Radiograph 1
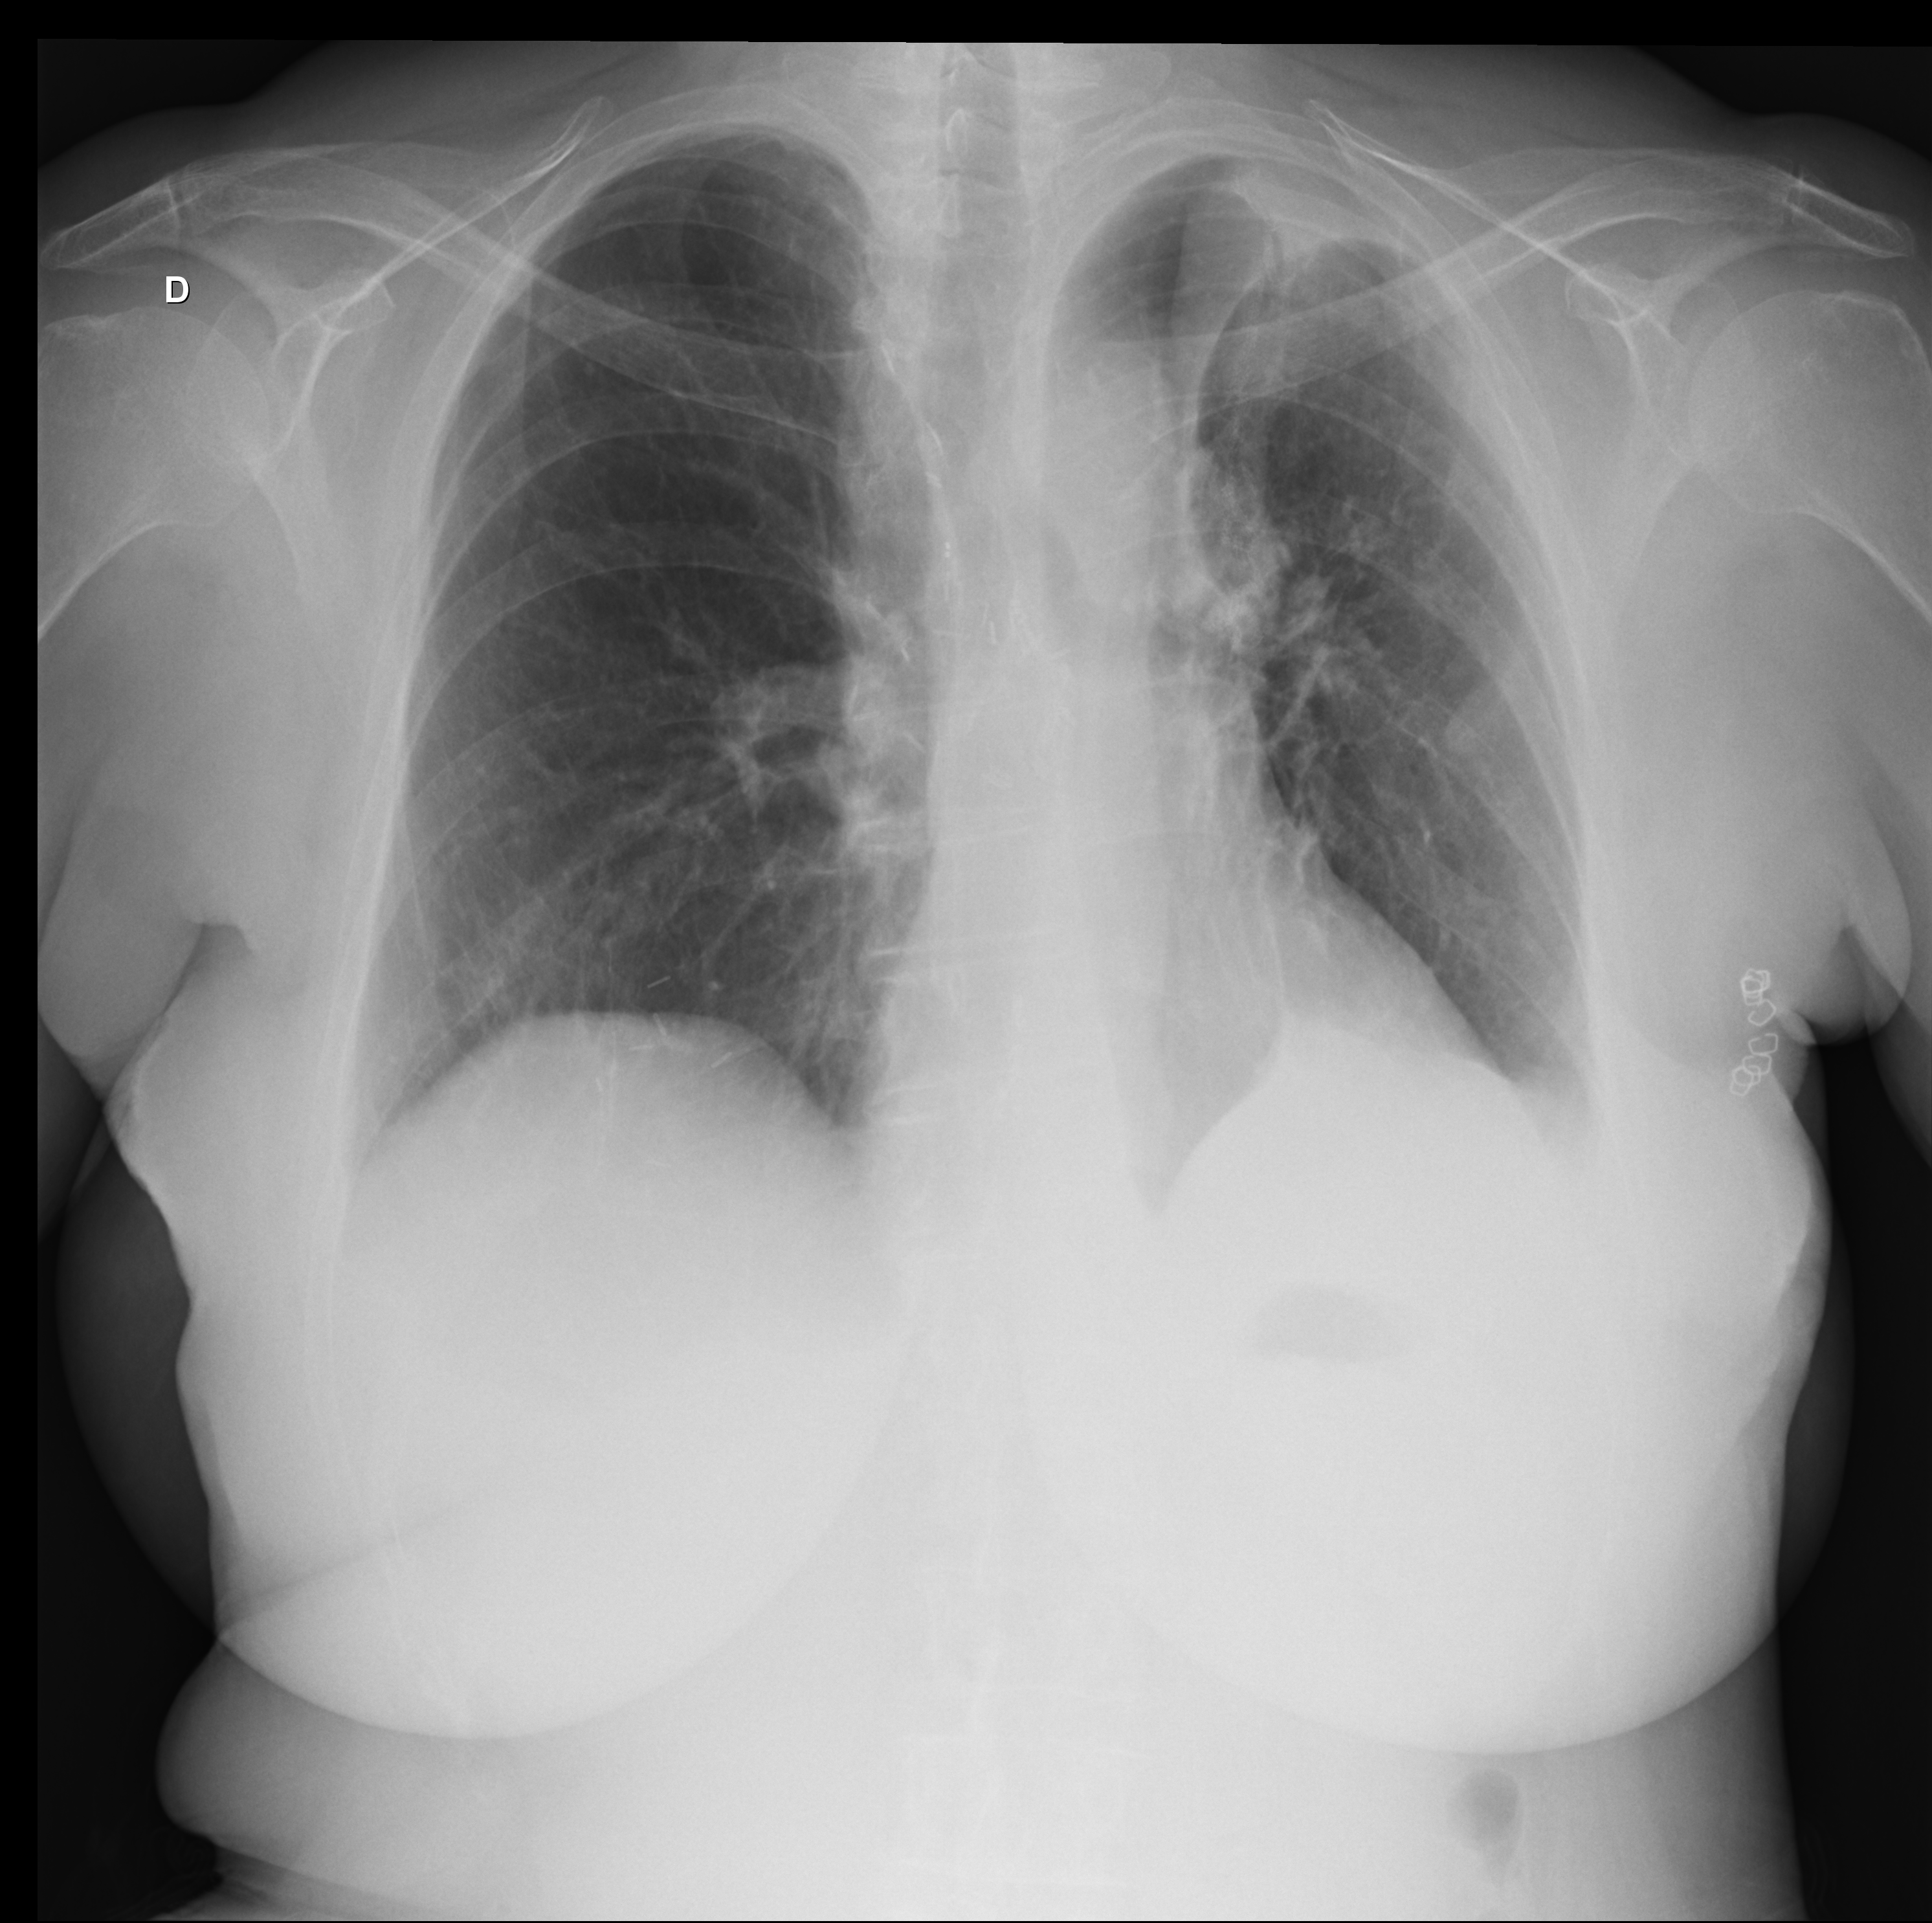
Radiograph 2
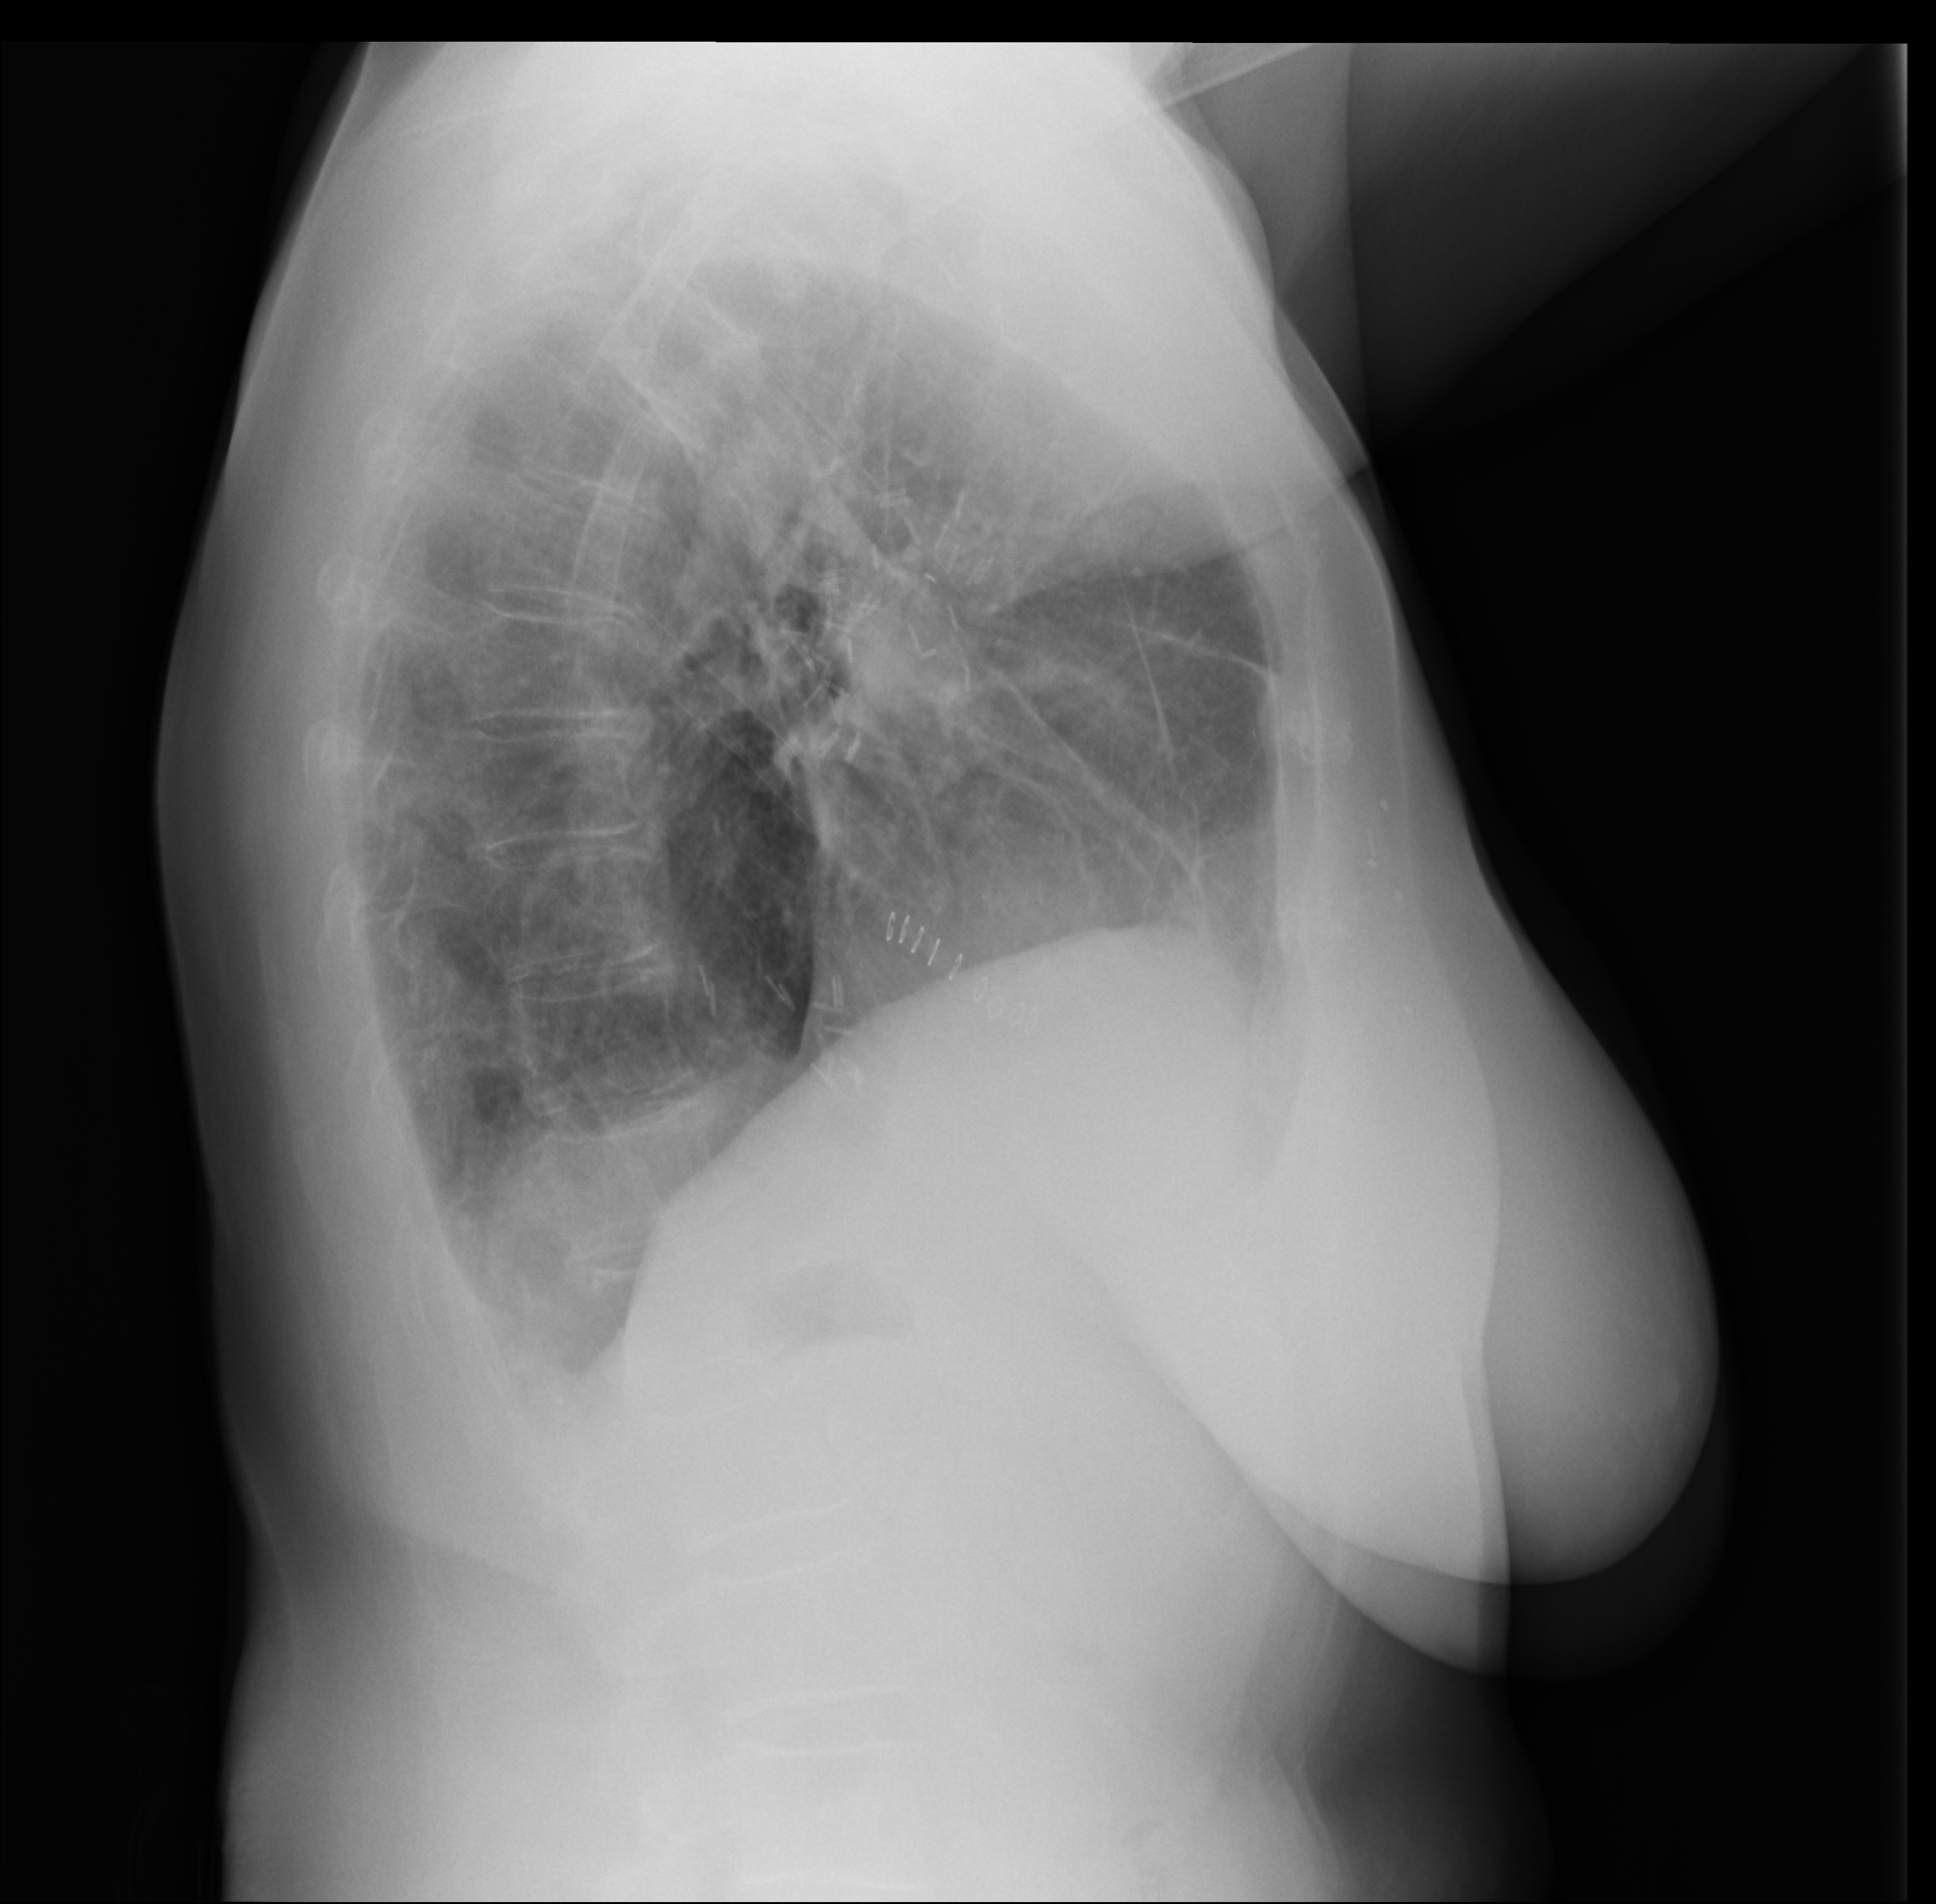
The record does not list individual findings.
Examination: chest radiography. Views: PA (Radiograph 1), lateral (Radiograph 2).
COVID-19 swab result:
Negative (virus not detected).
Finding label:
Radiological finding recorded.